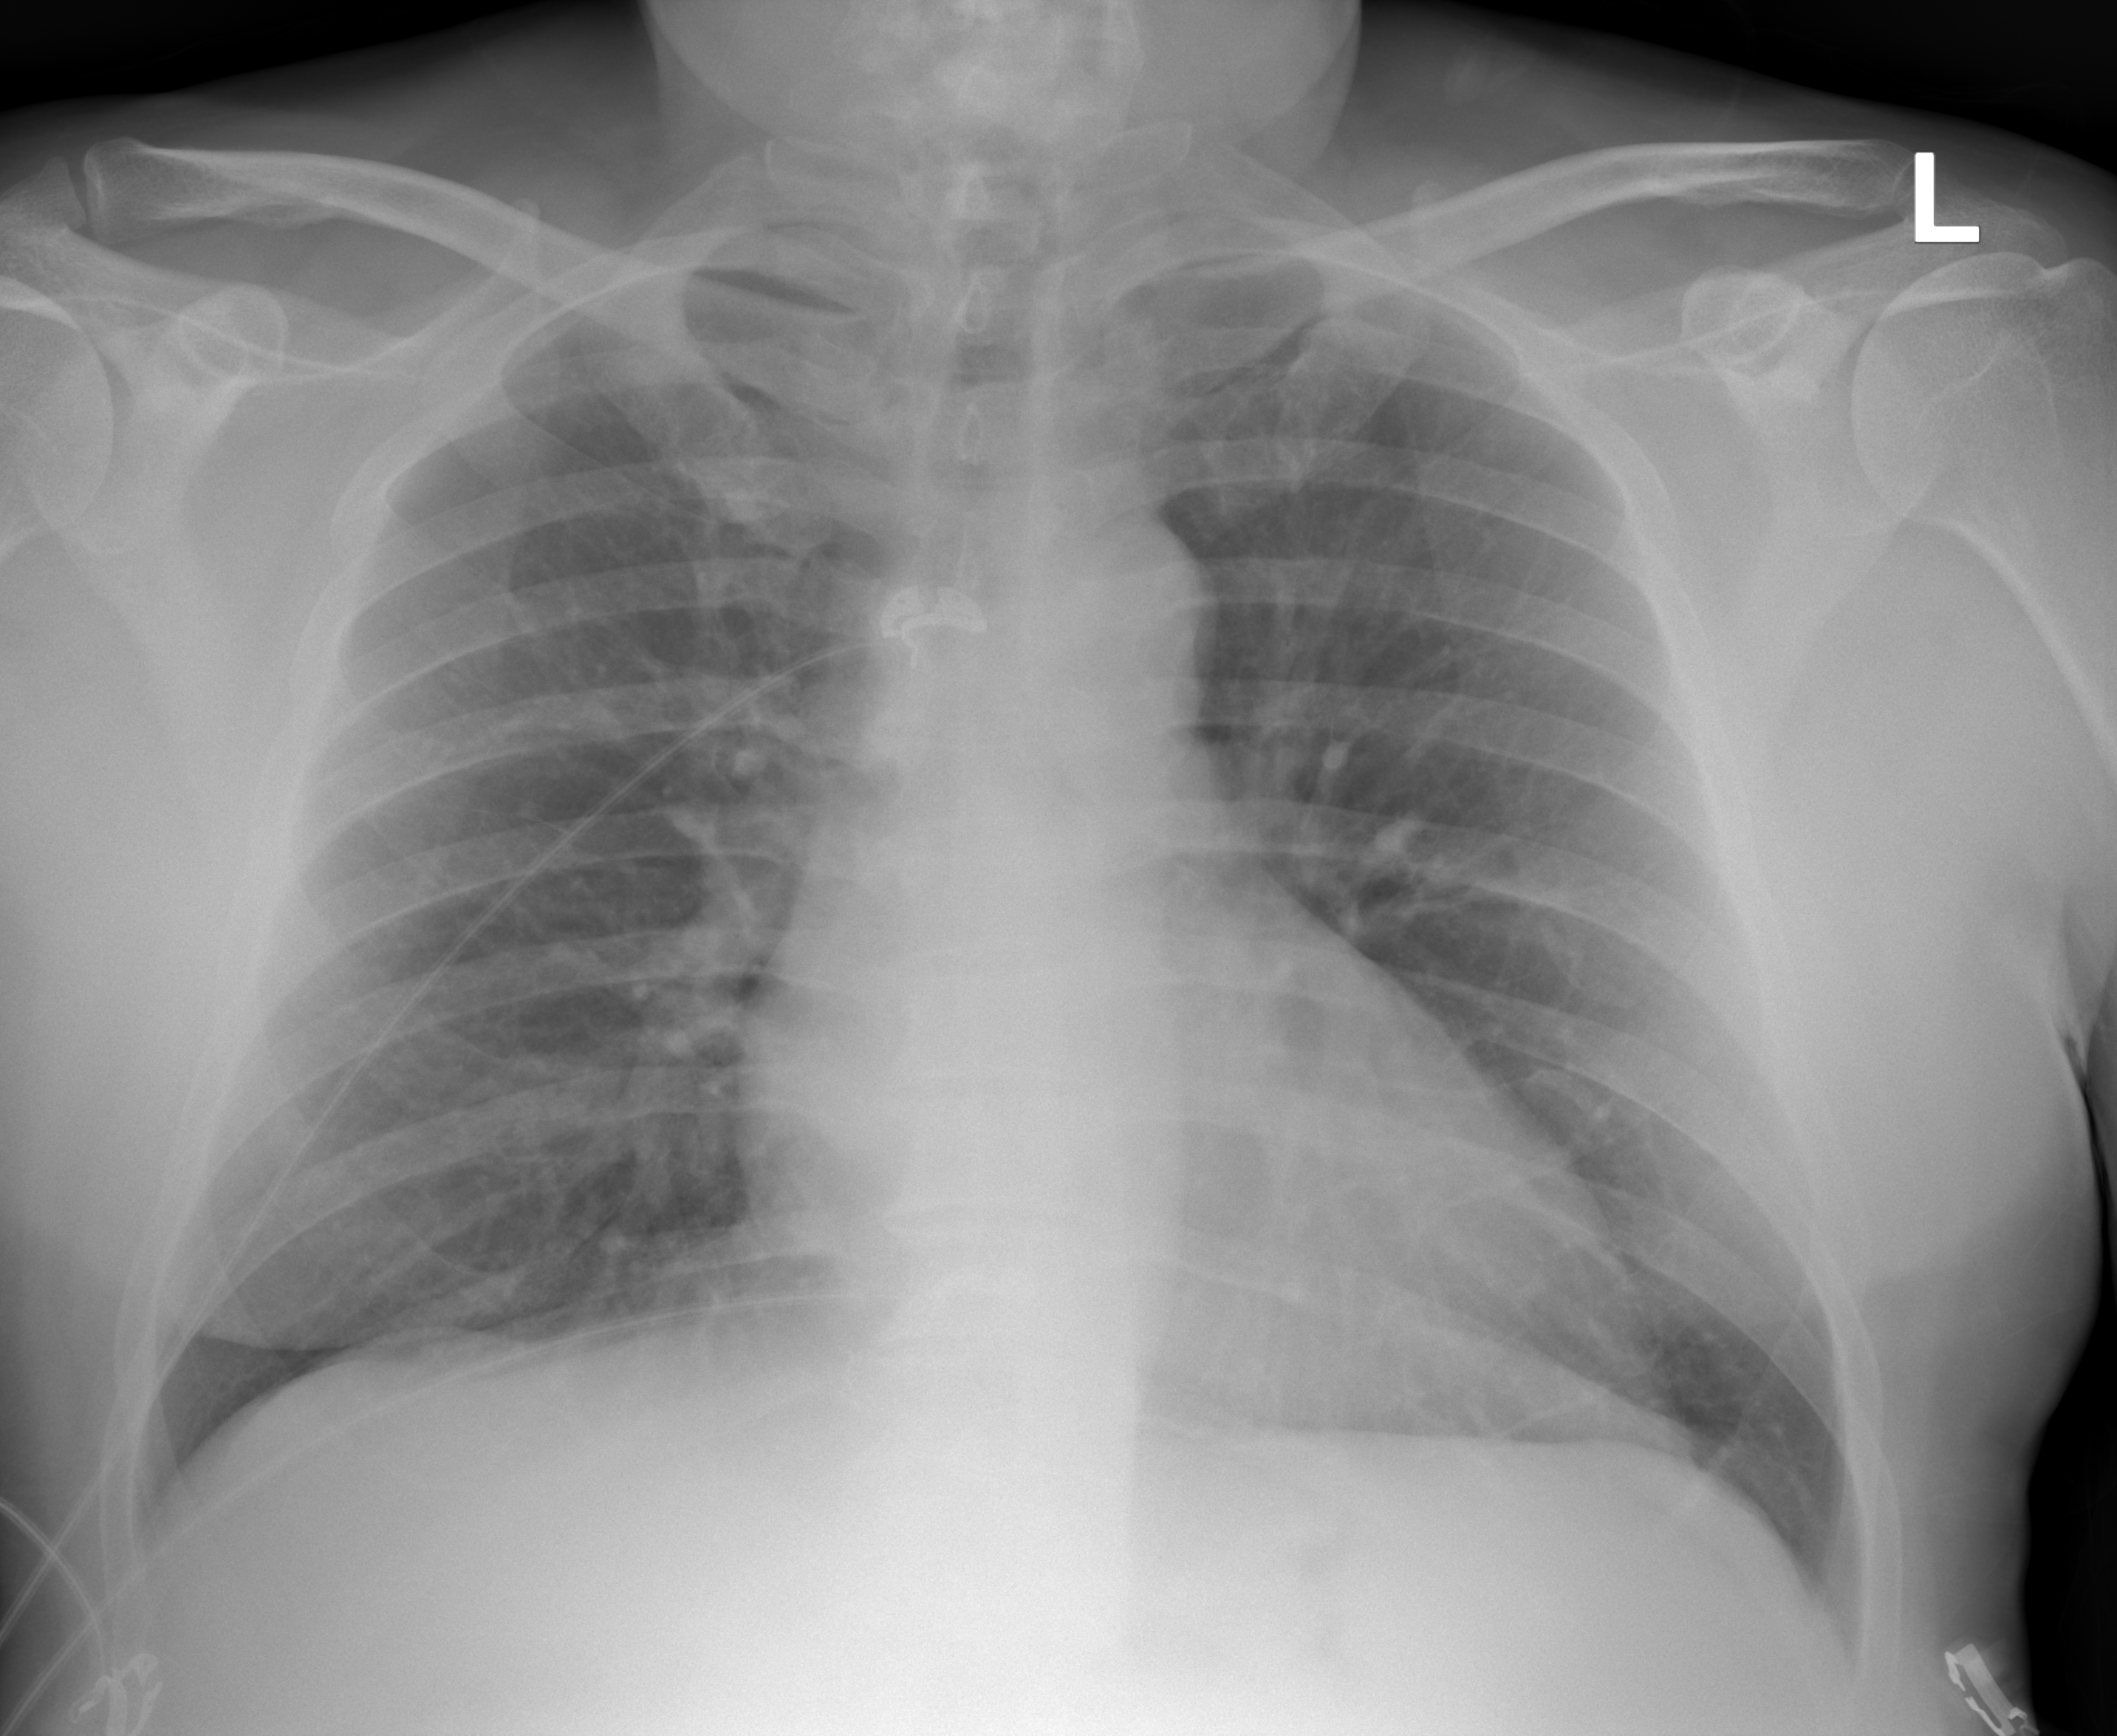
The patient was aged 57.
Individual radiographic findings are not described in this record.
Study: chest radiograph
View: AP
Patient sex: male
SARS-CoV-2 swab result: positive
Finding label: no apparent lung finding recorded